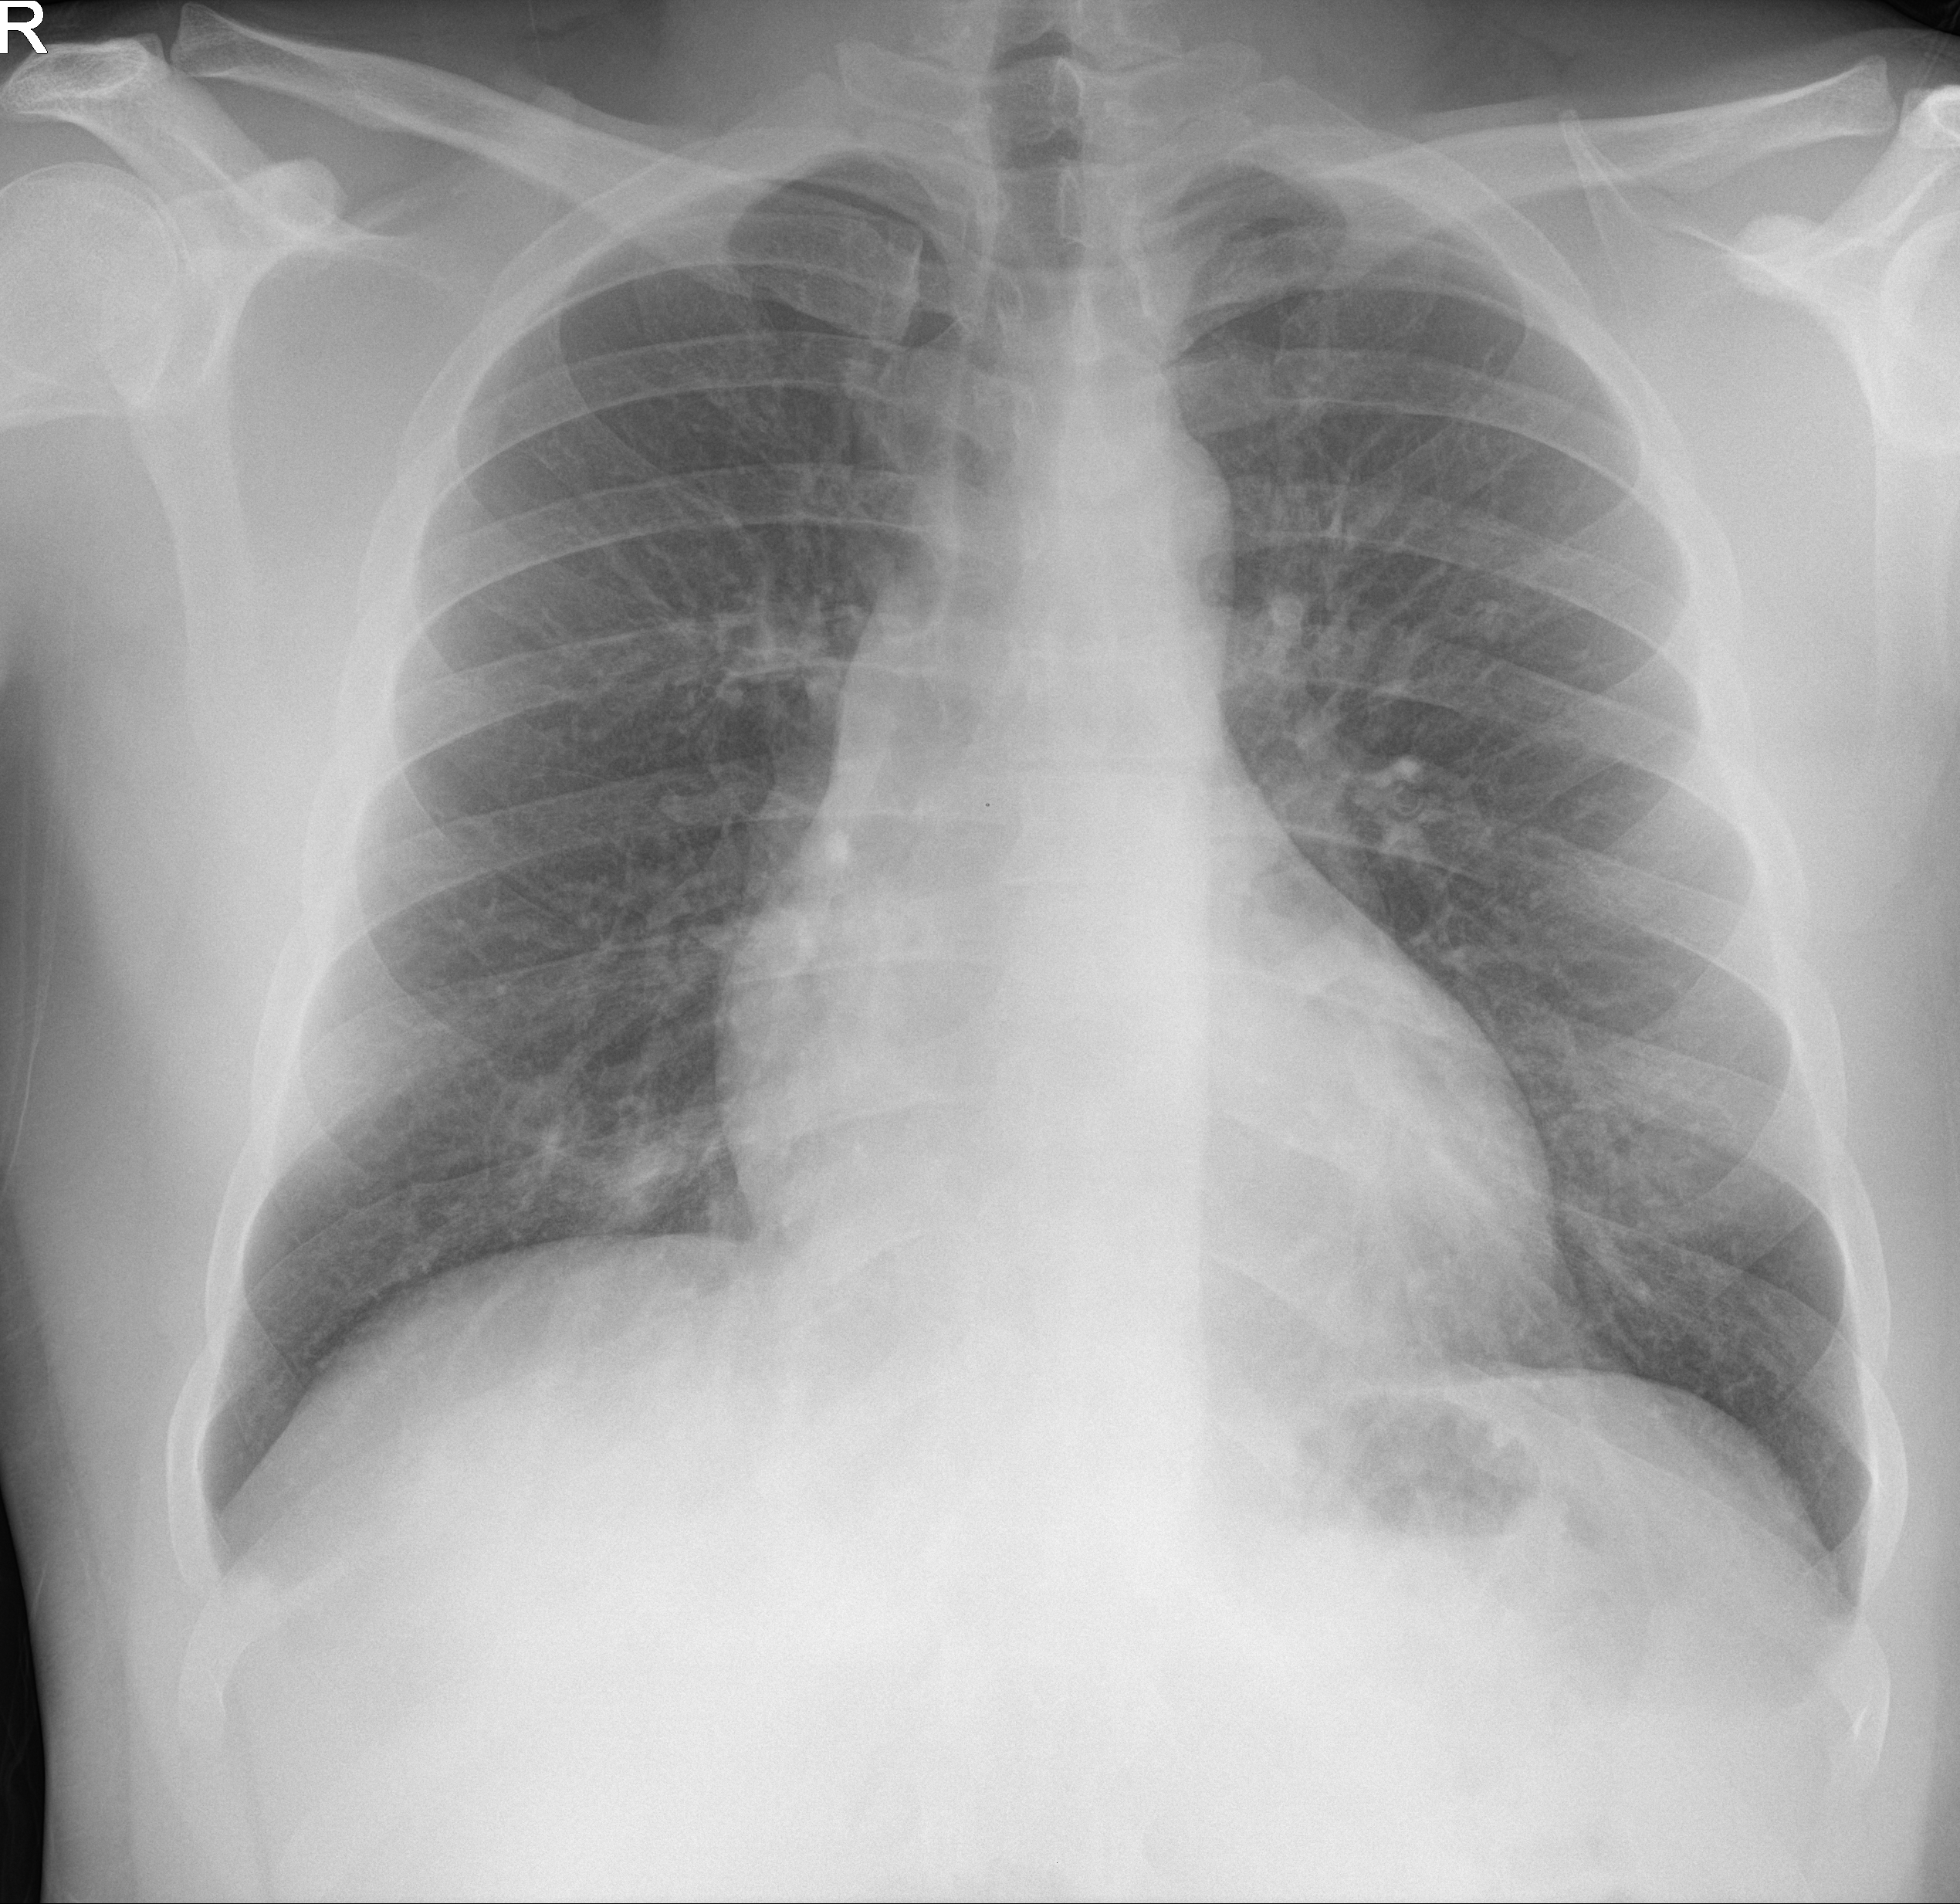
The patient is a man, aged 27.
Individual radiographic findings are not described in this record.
Plain film of the chest, PA view.
Laboratory testing of a nasopharyngeal swab was positive for SARS-CoV-2.